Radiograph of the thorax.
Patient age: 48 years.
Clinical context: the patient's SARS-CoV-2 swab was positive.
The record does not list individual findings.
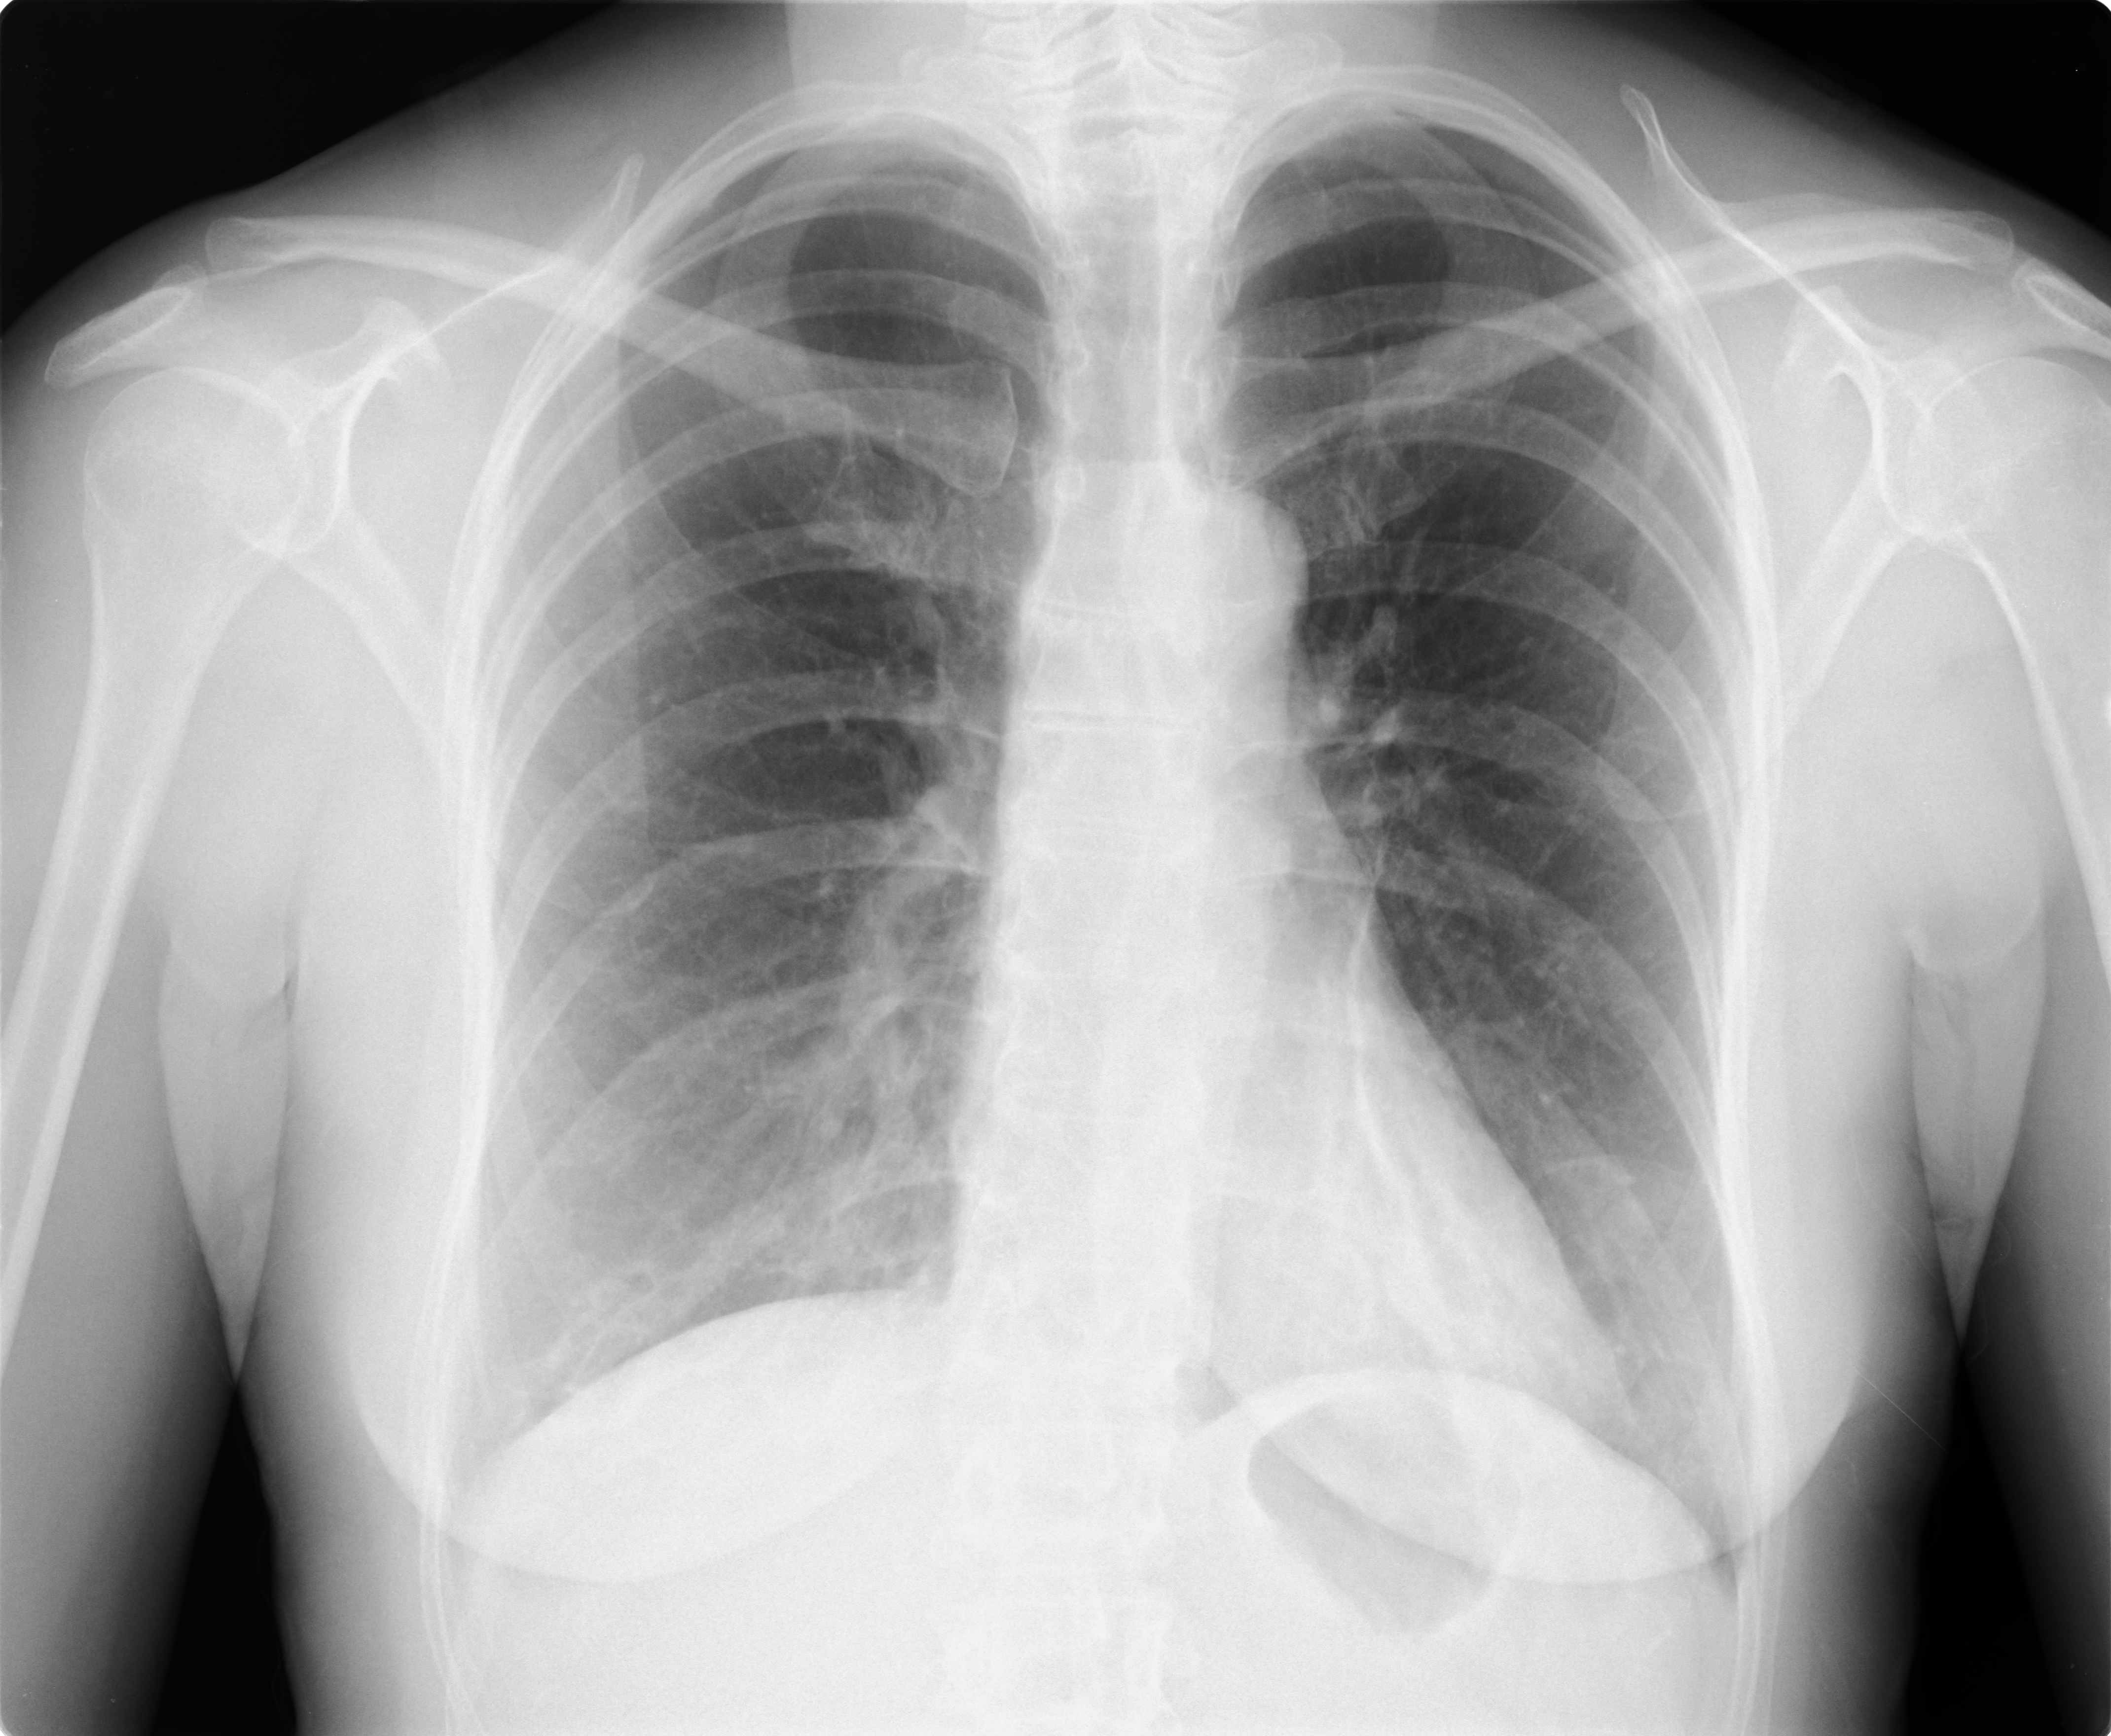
{
  "patient_sex": "female",
  "radiologist_label": "abnormal (finding recorded)"
}